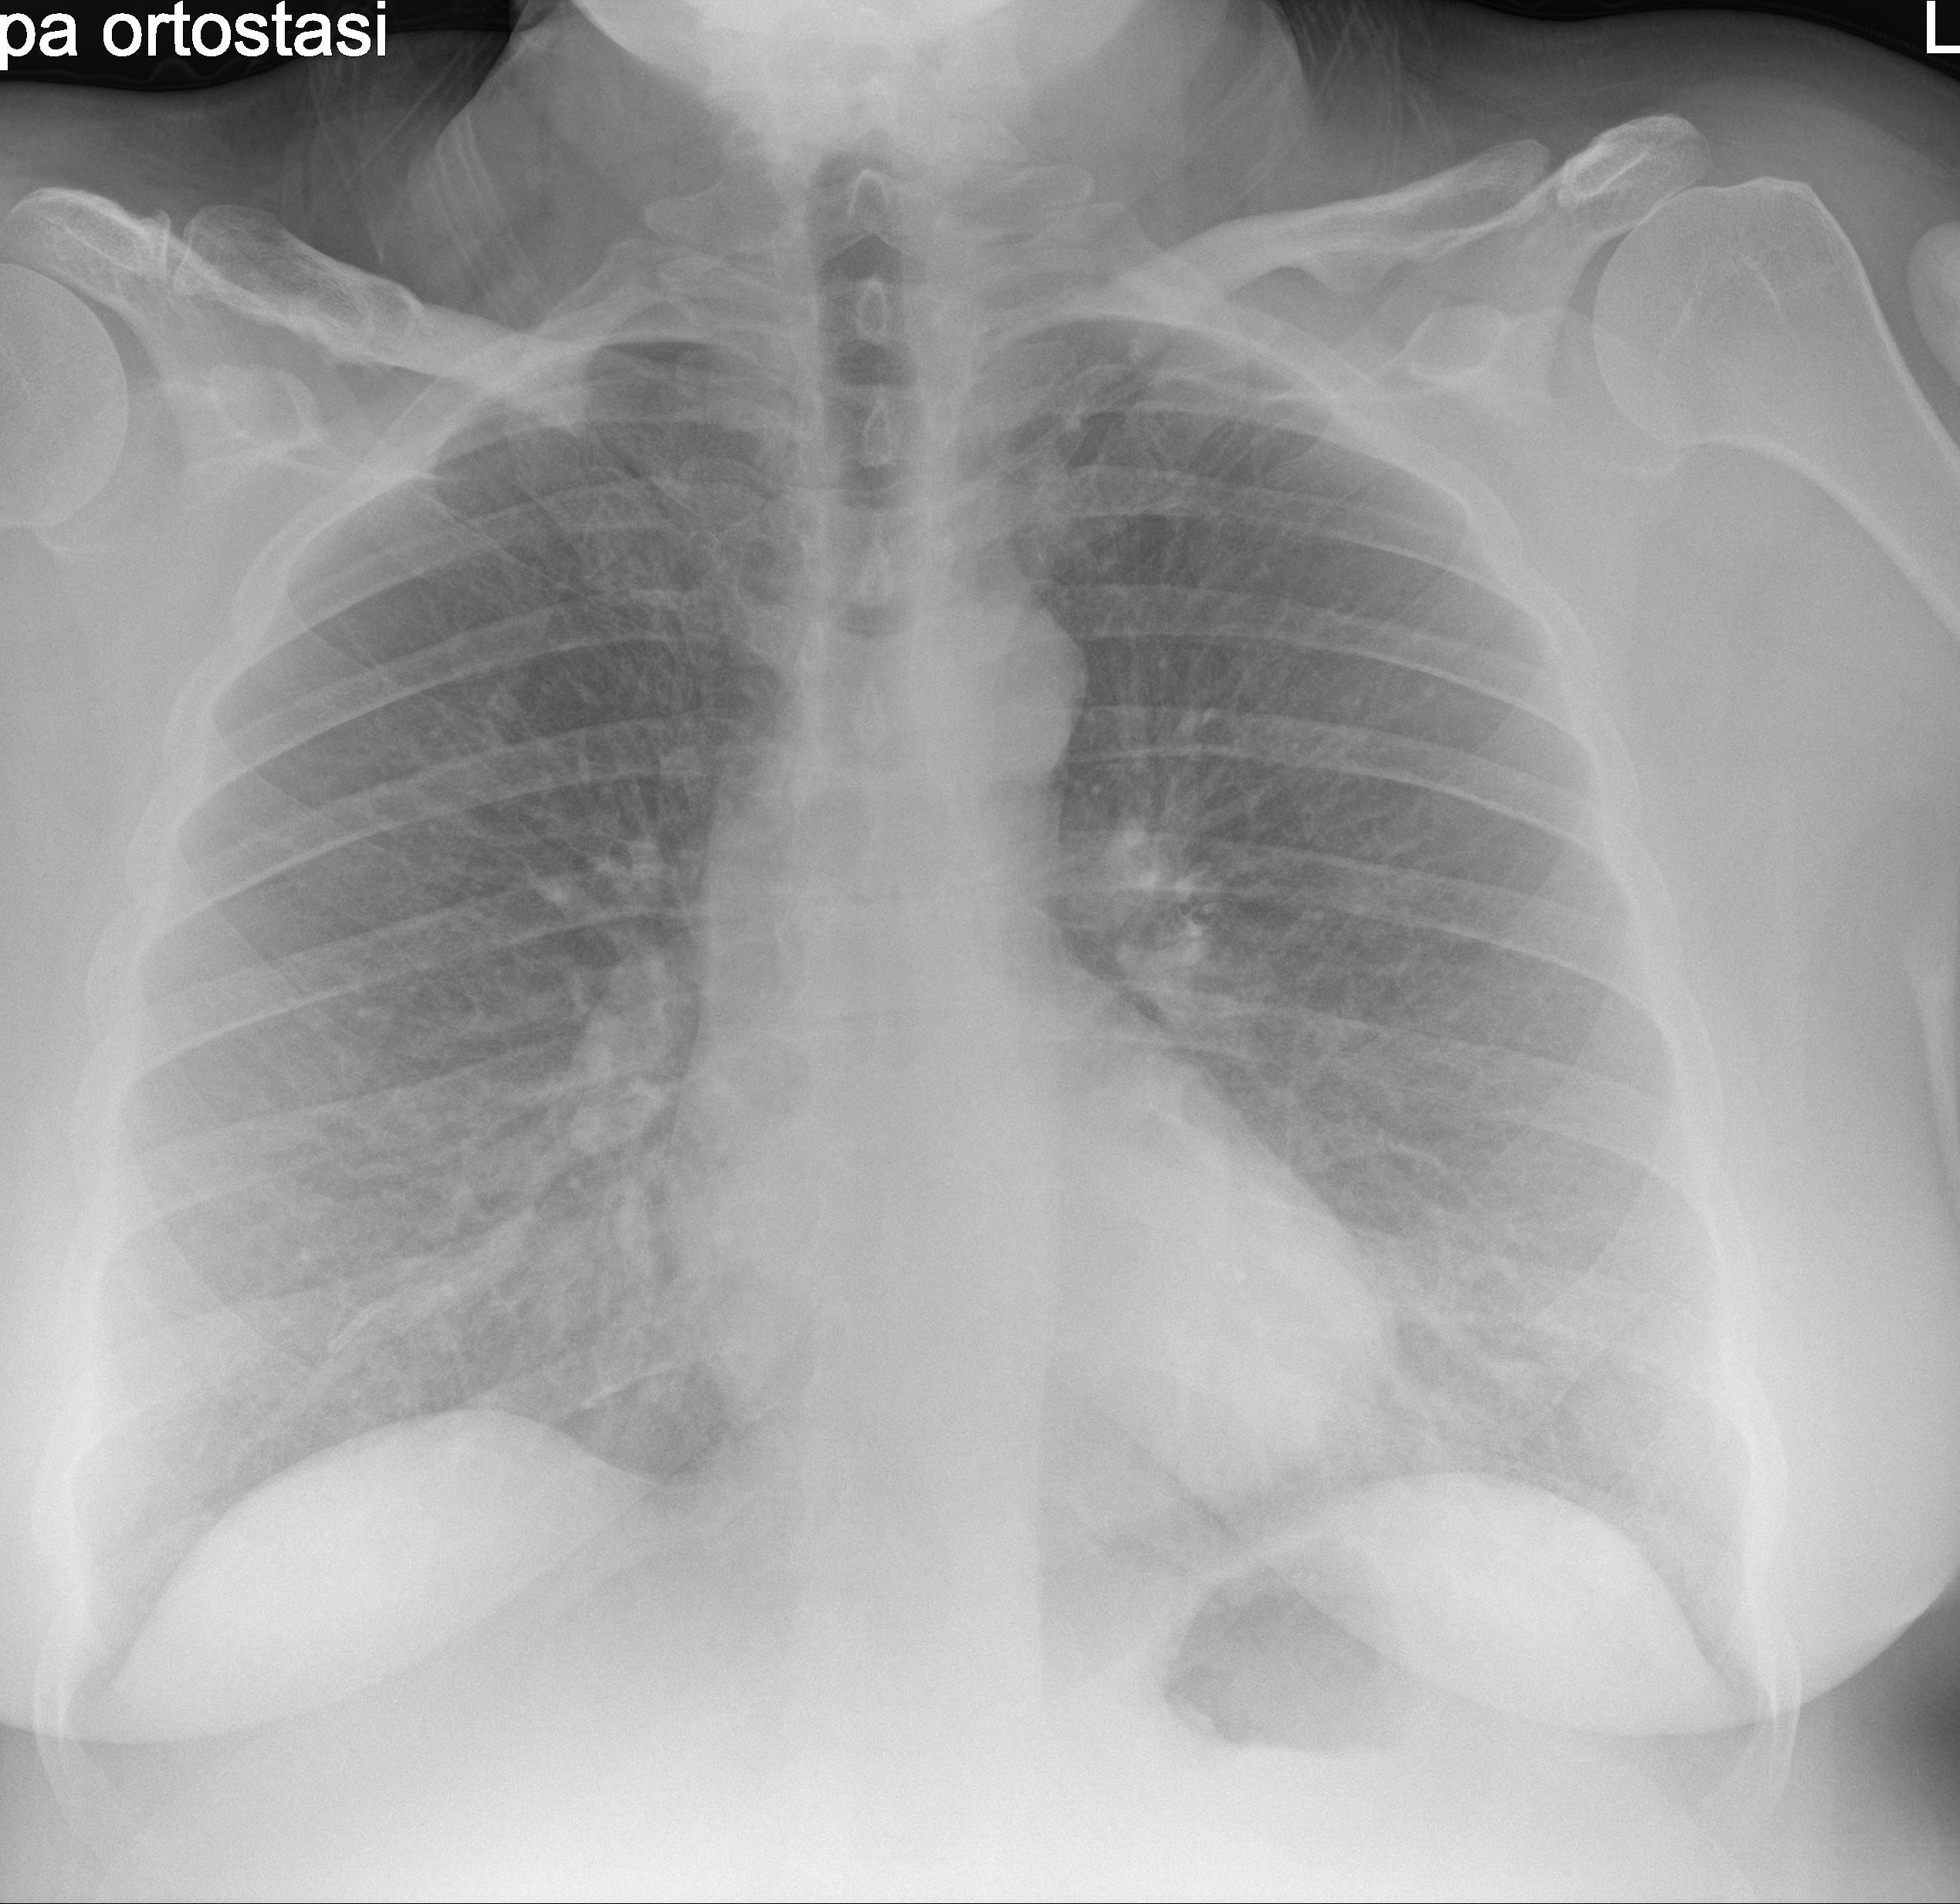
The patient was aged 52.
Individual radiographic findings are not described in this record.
Study: CXR
View: PA (posteroanterior)
Patient sex: female
SARS-CoV-2 swab result: negative